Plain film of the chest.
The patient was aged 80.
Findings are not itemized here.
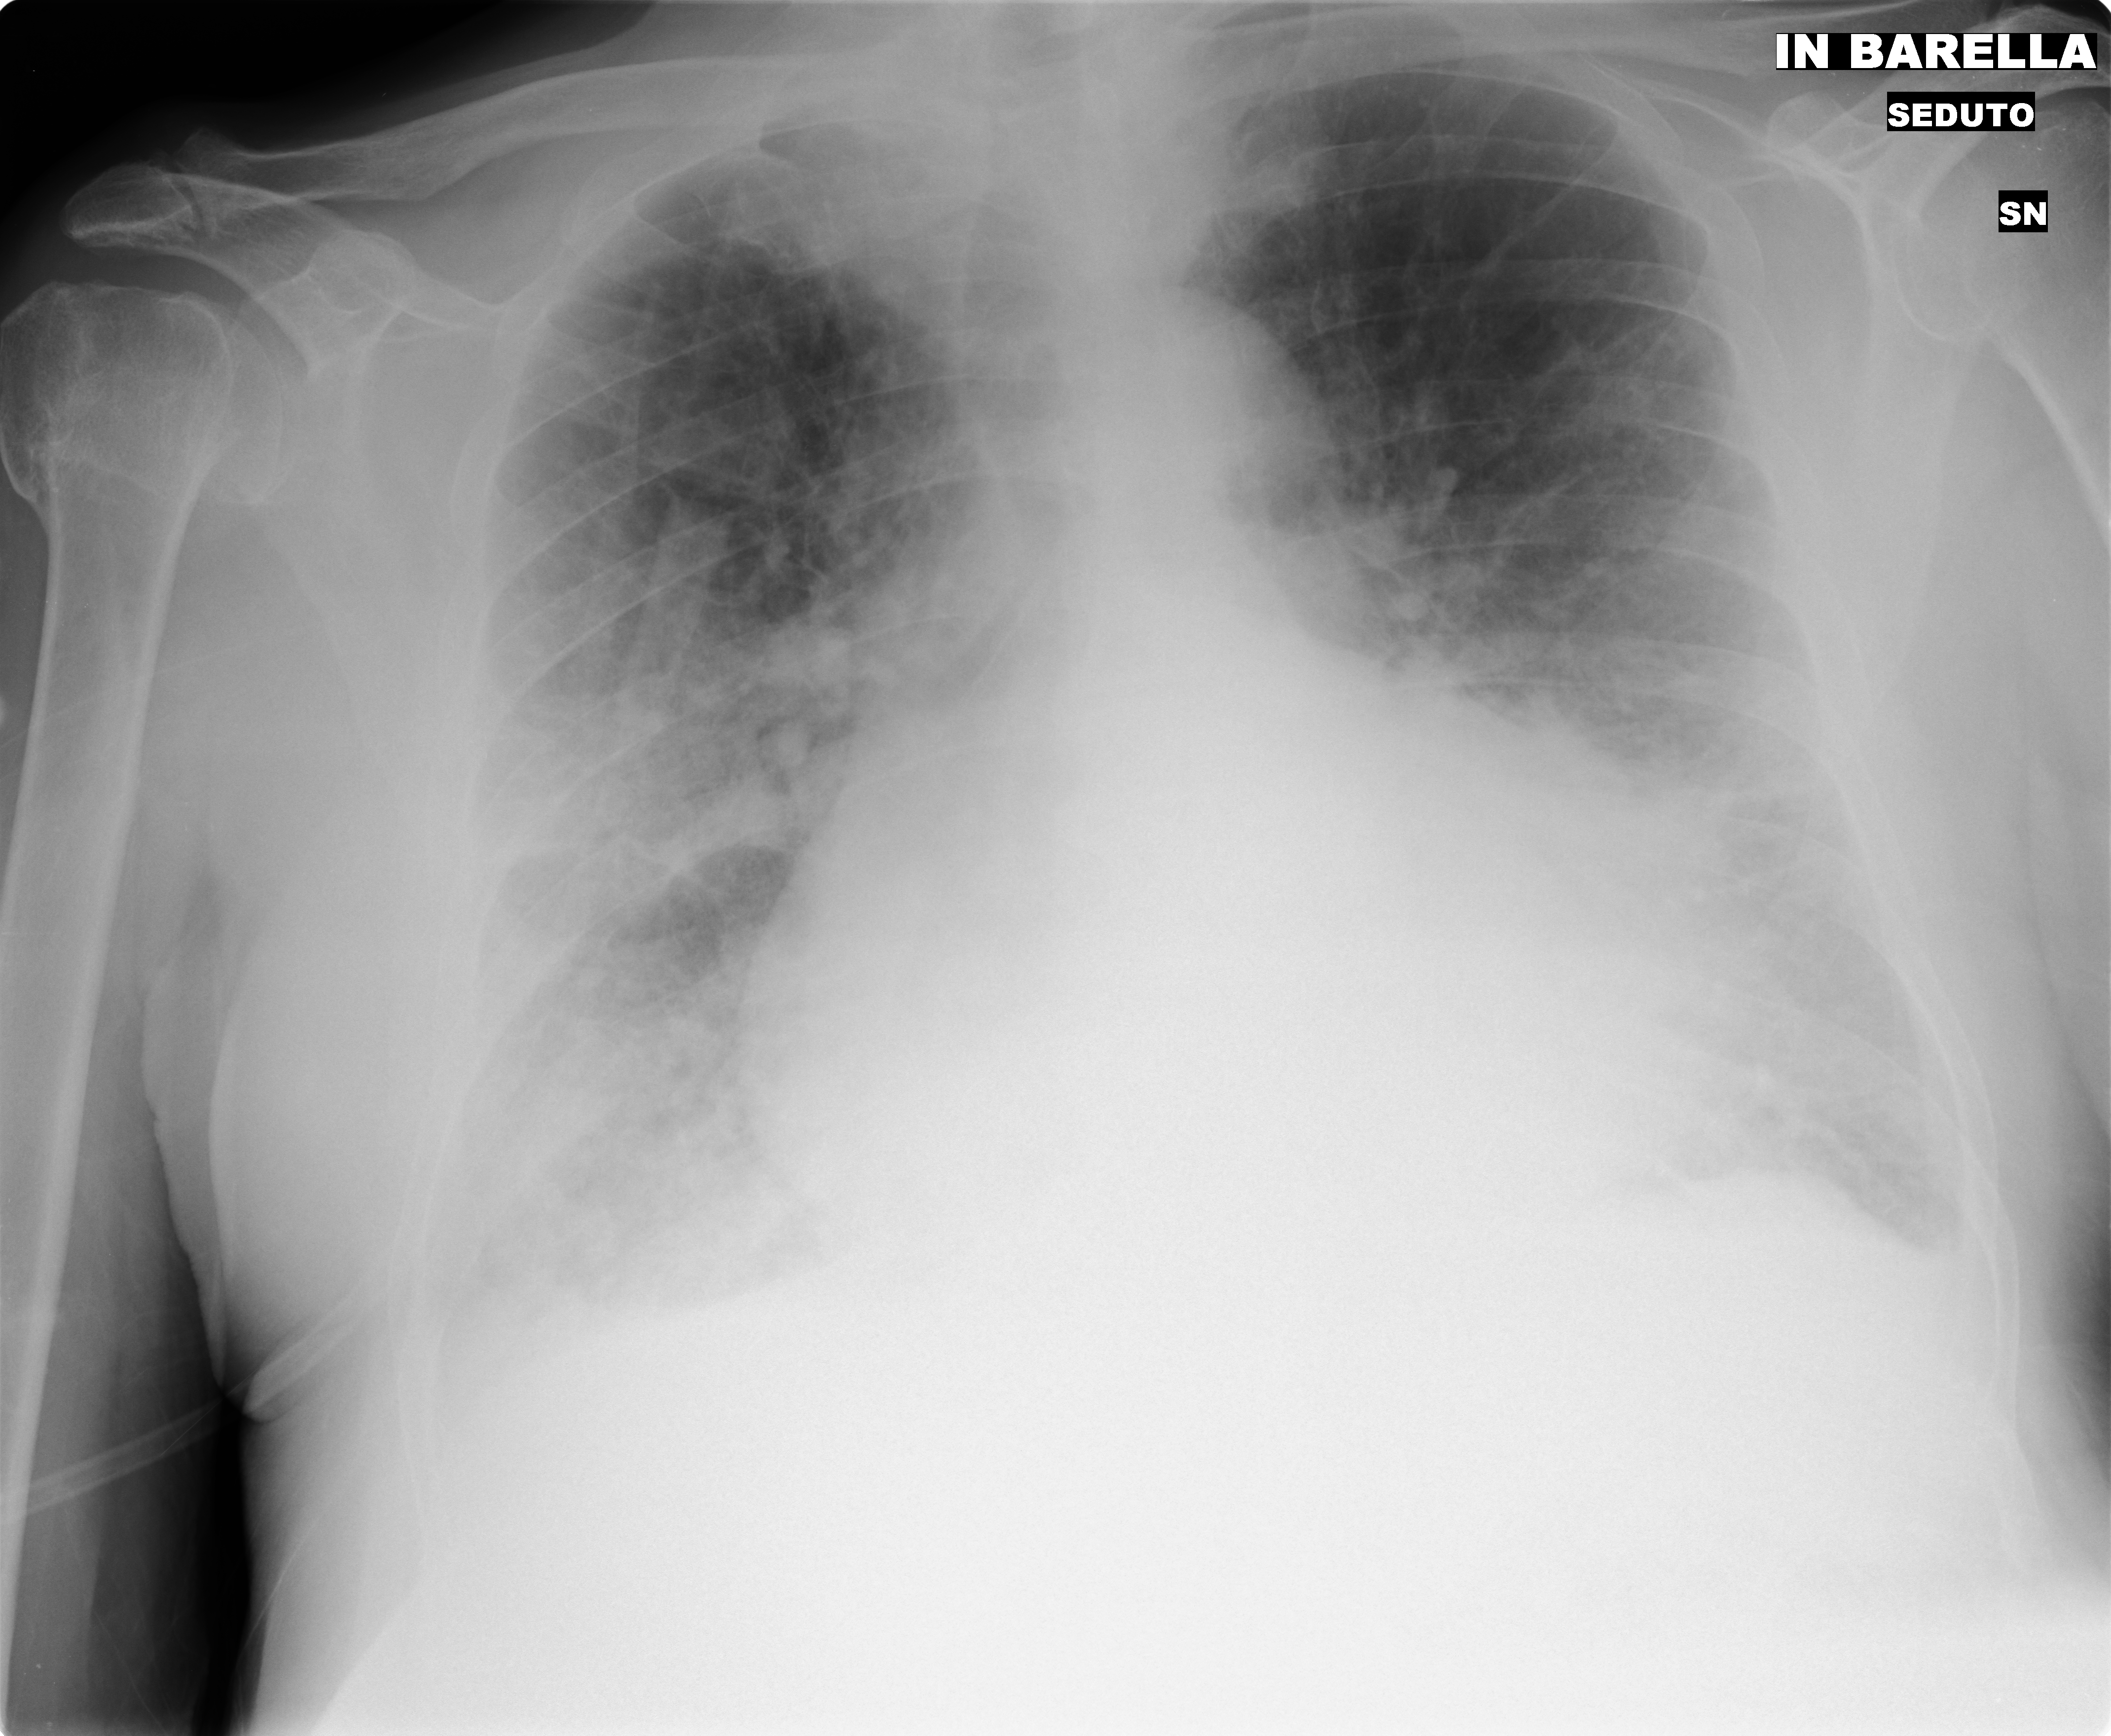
Patient sex: male
SARS-CoV-2 swab result: positive
Radiologists' label: abnormal finding present